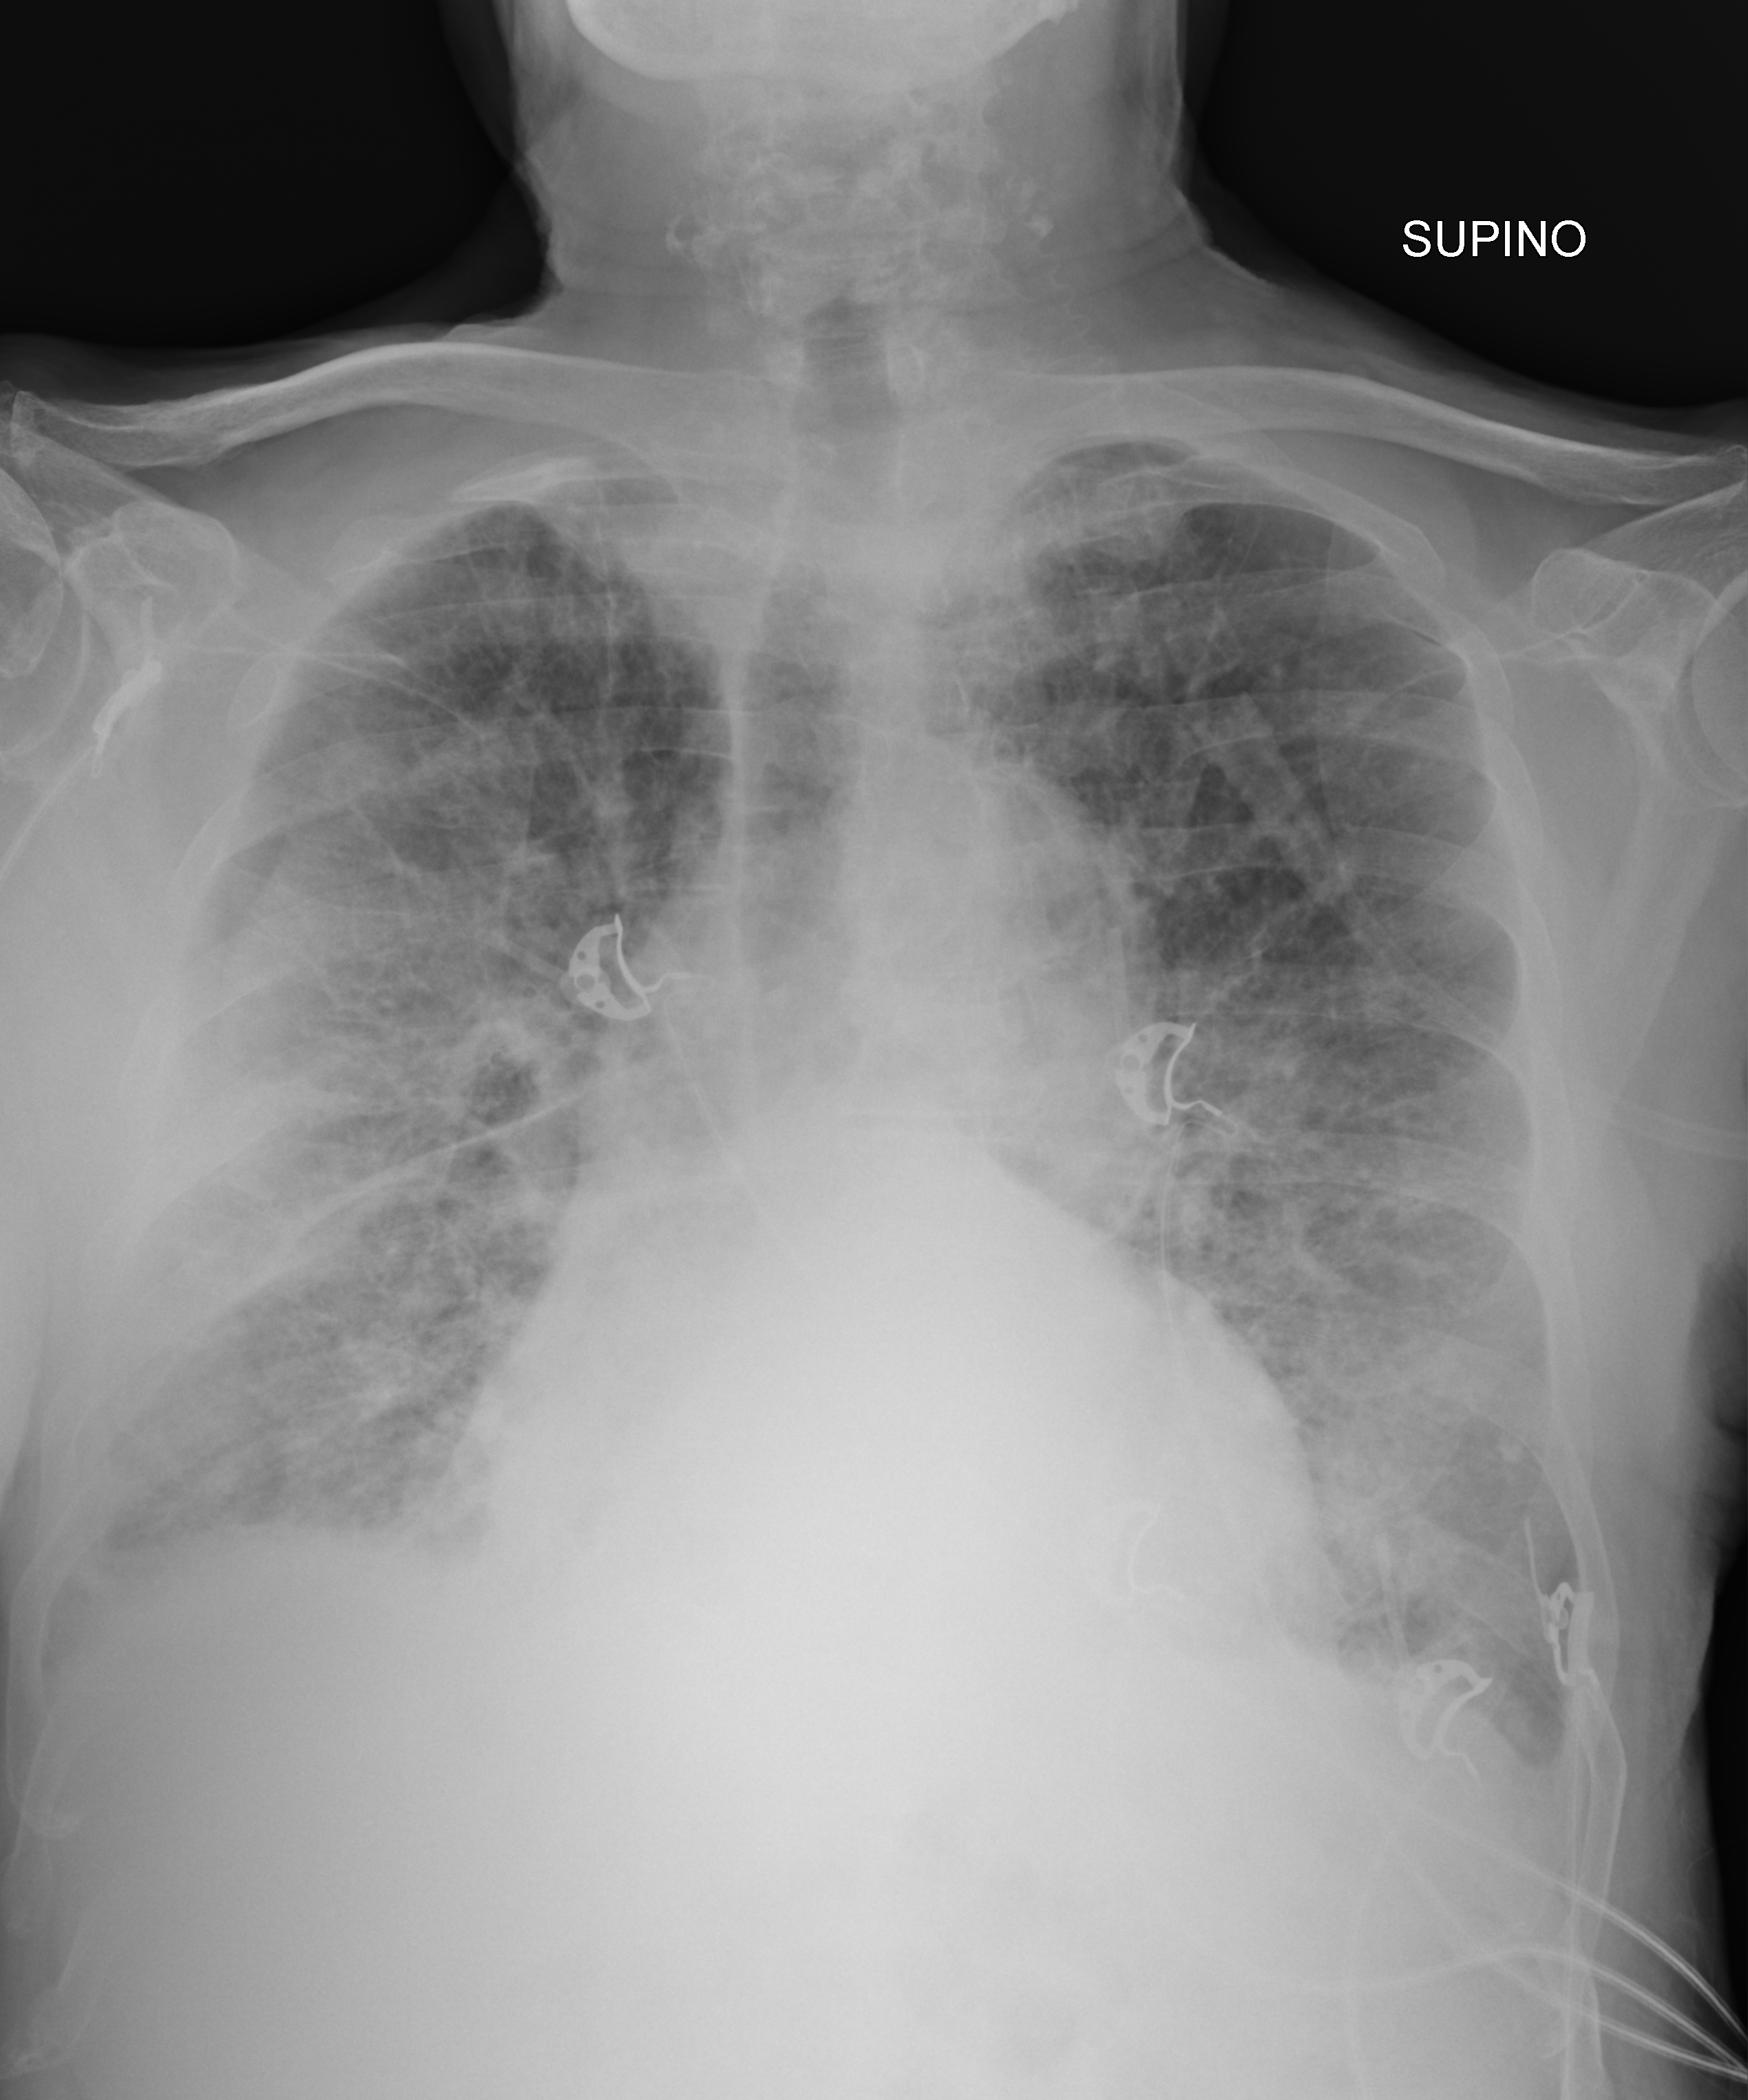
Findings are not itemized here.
Plain film of the chest, AP (anteroposterior) view.
The nasopharyngeal swab was negative for SARS-CoV-2.
At least one radiological finding was recorded.